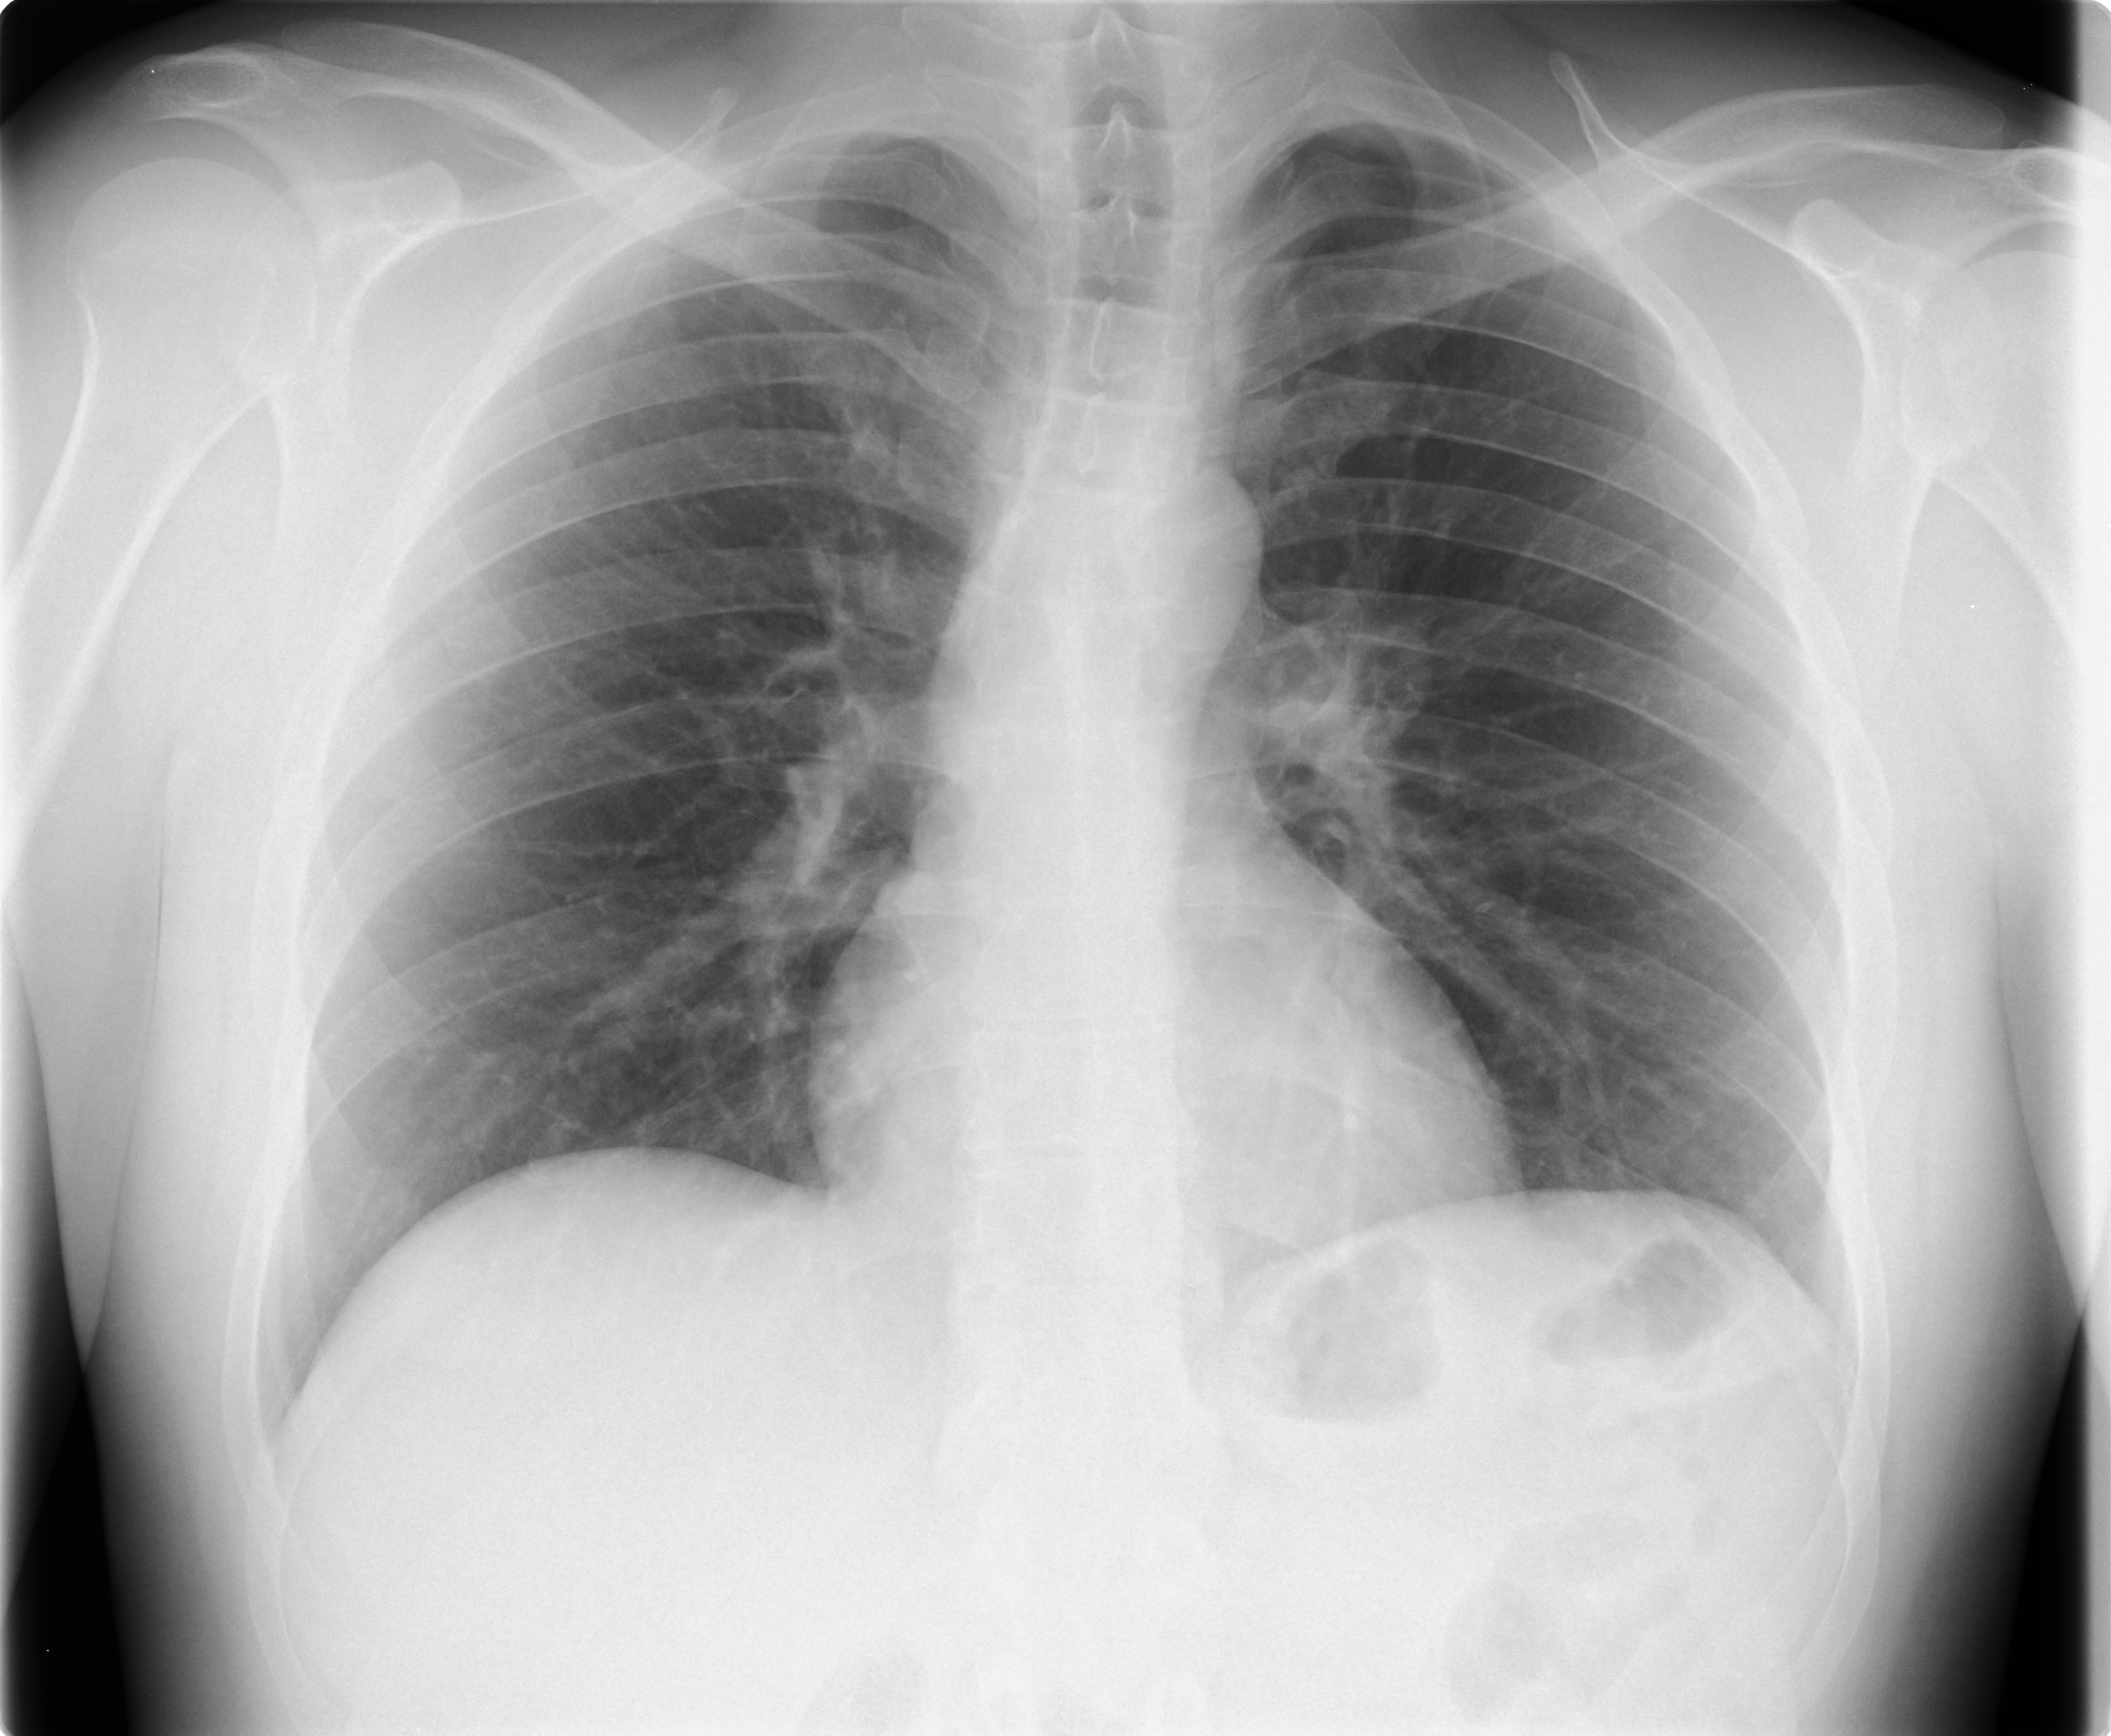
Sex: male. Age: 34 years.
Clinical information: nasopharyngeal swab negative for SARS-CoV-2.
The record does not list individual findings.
Chest X-ray (CXR).
Radiologists classed the examination as showing no apparent lung pathology.